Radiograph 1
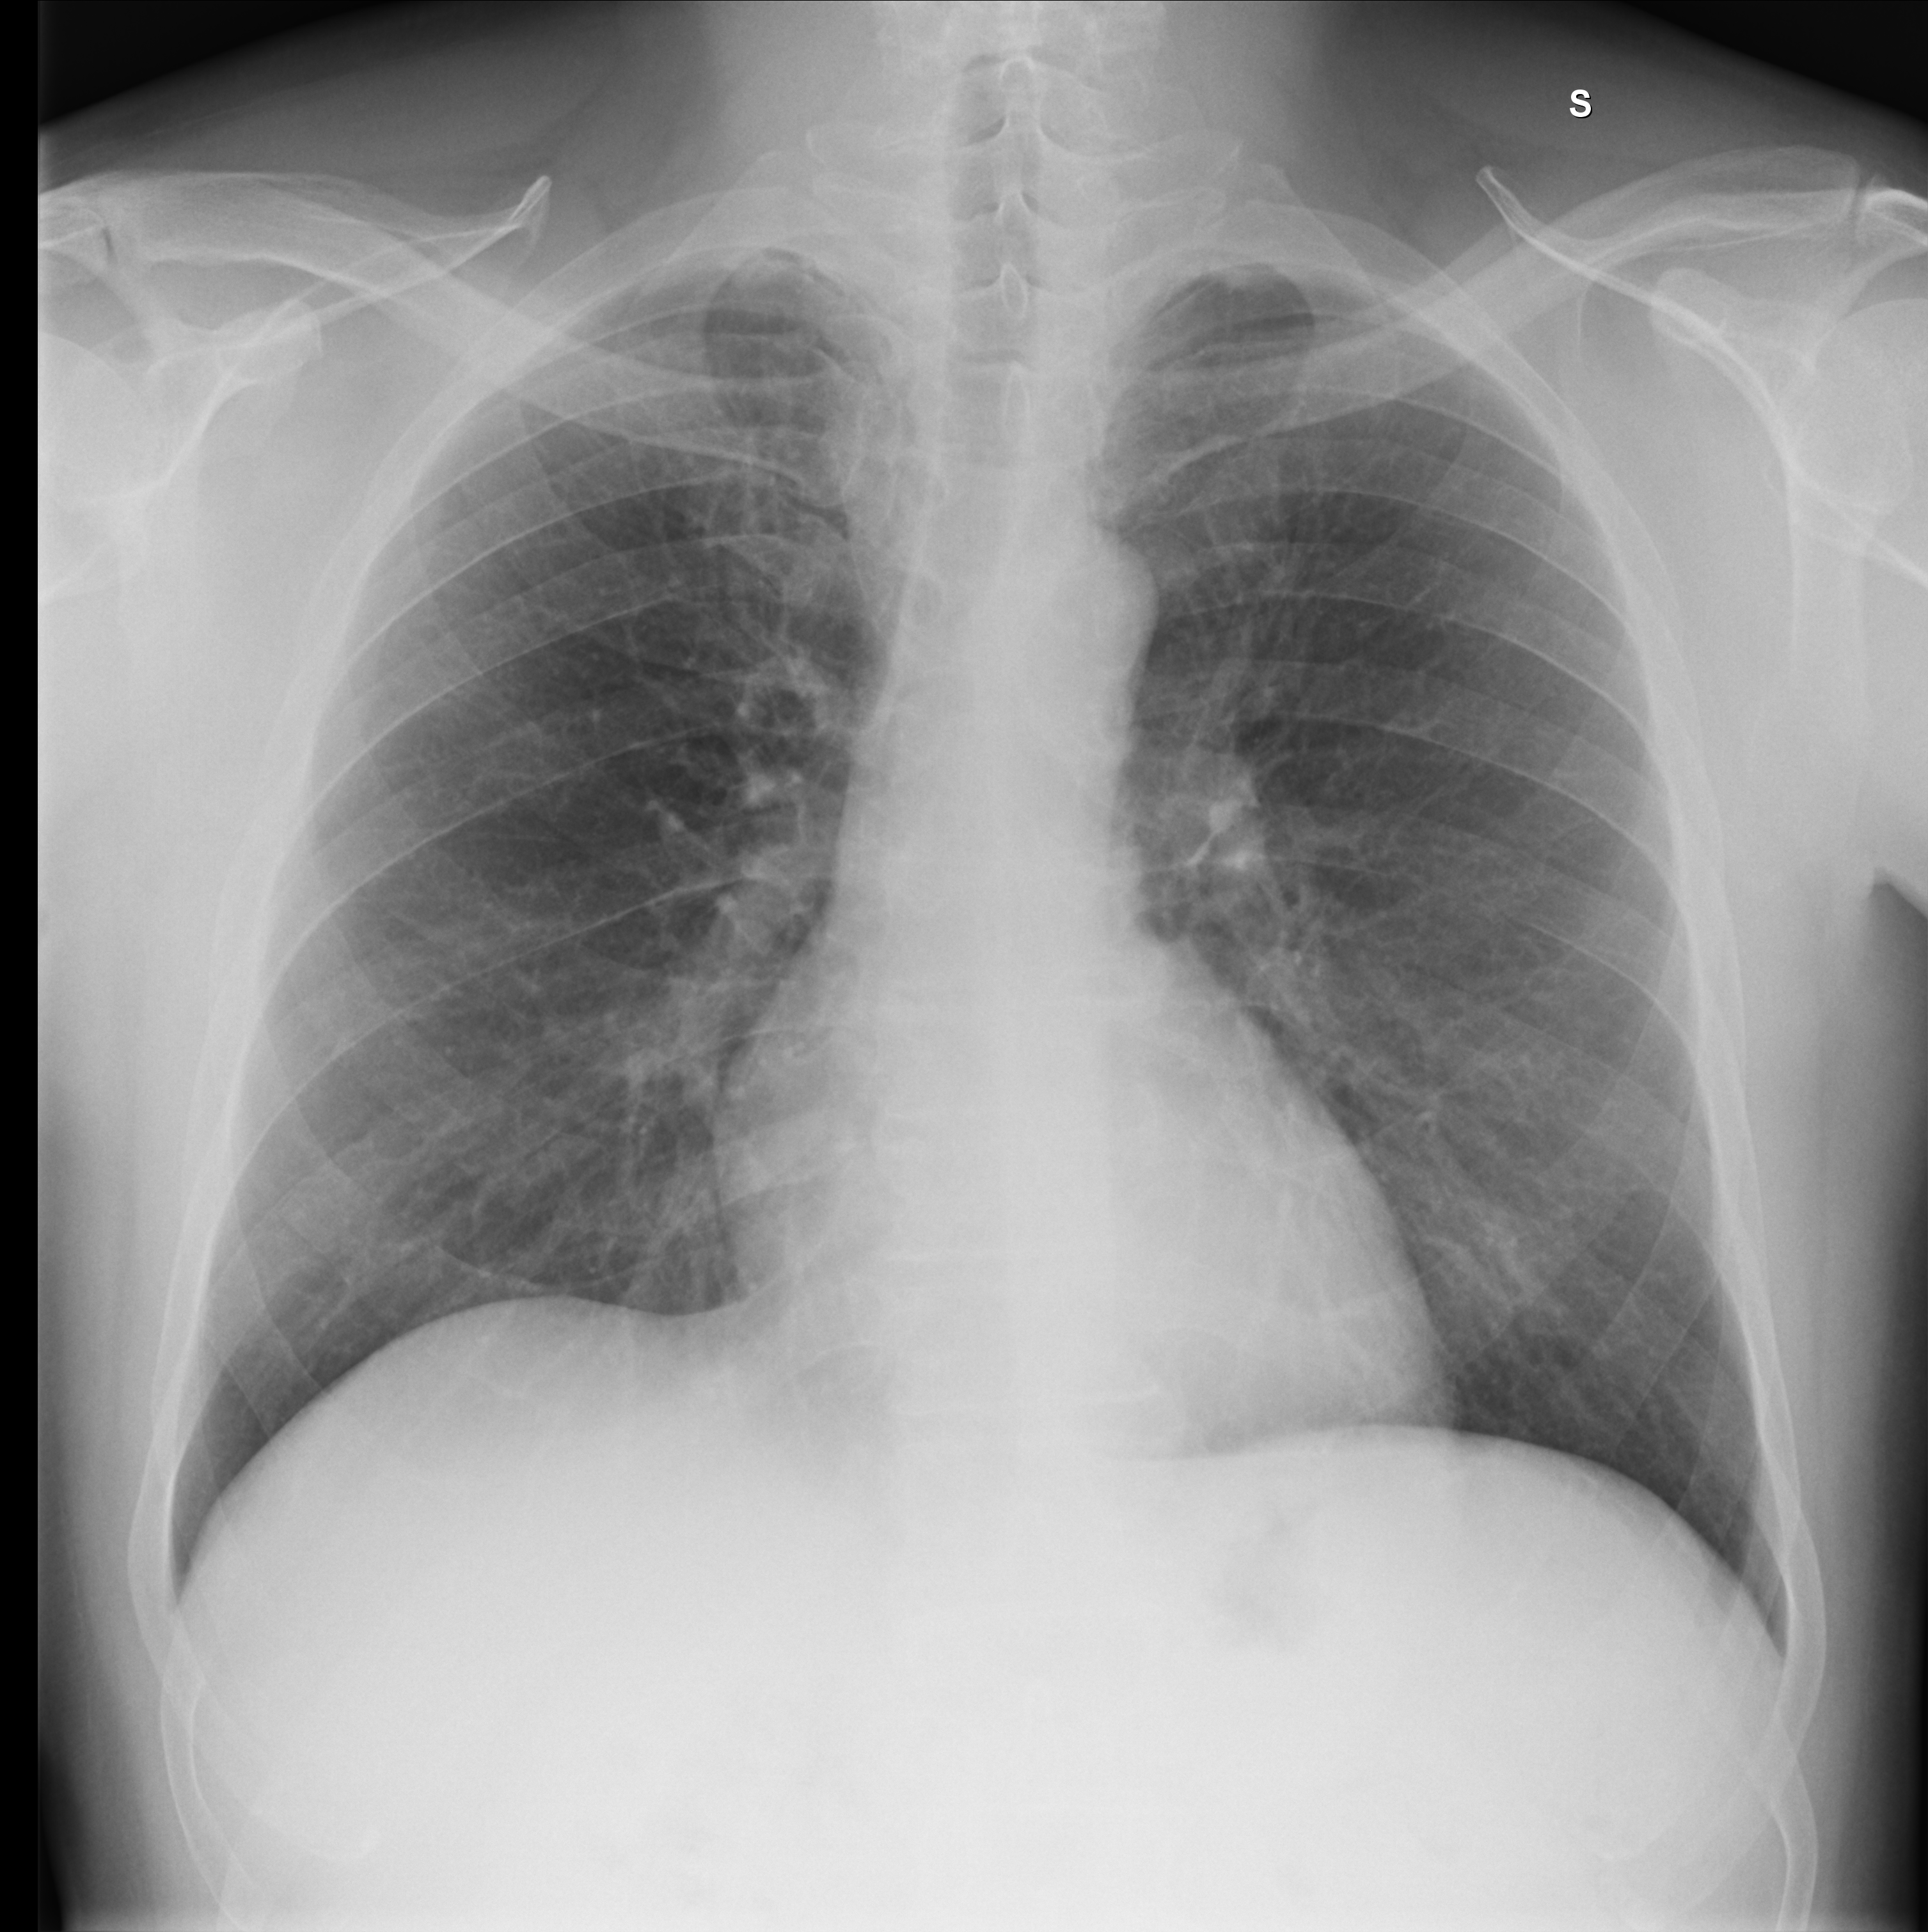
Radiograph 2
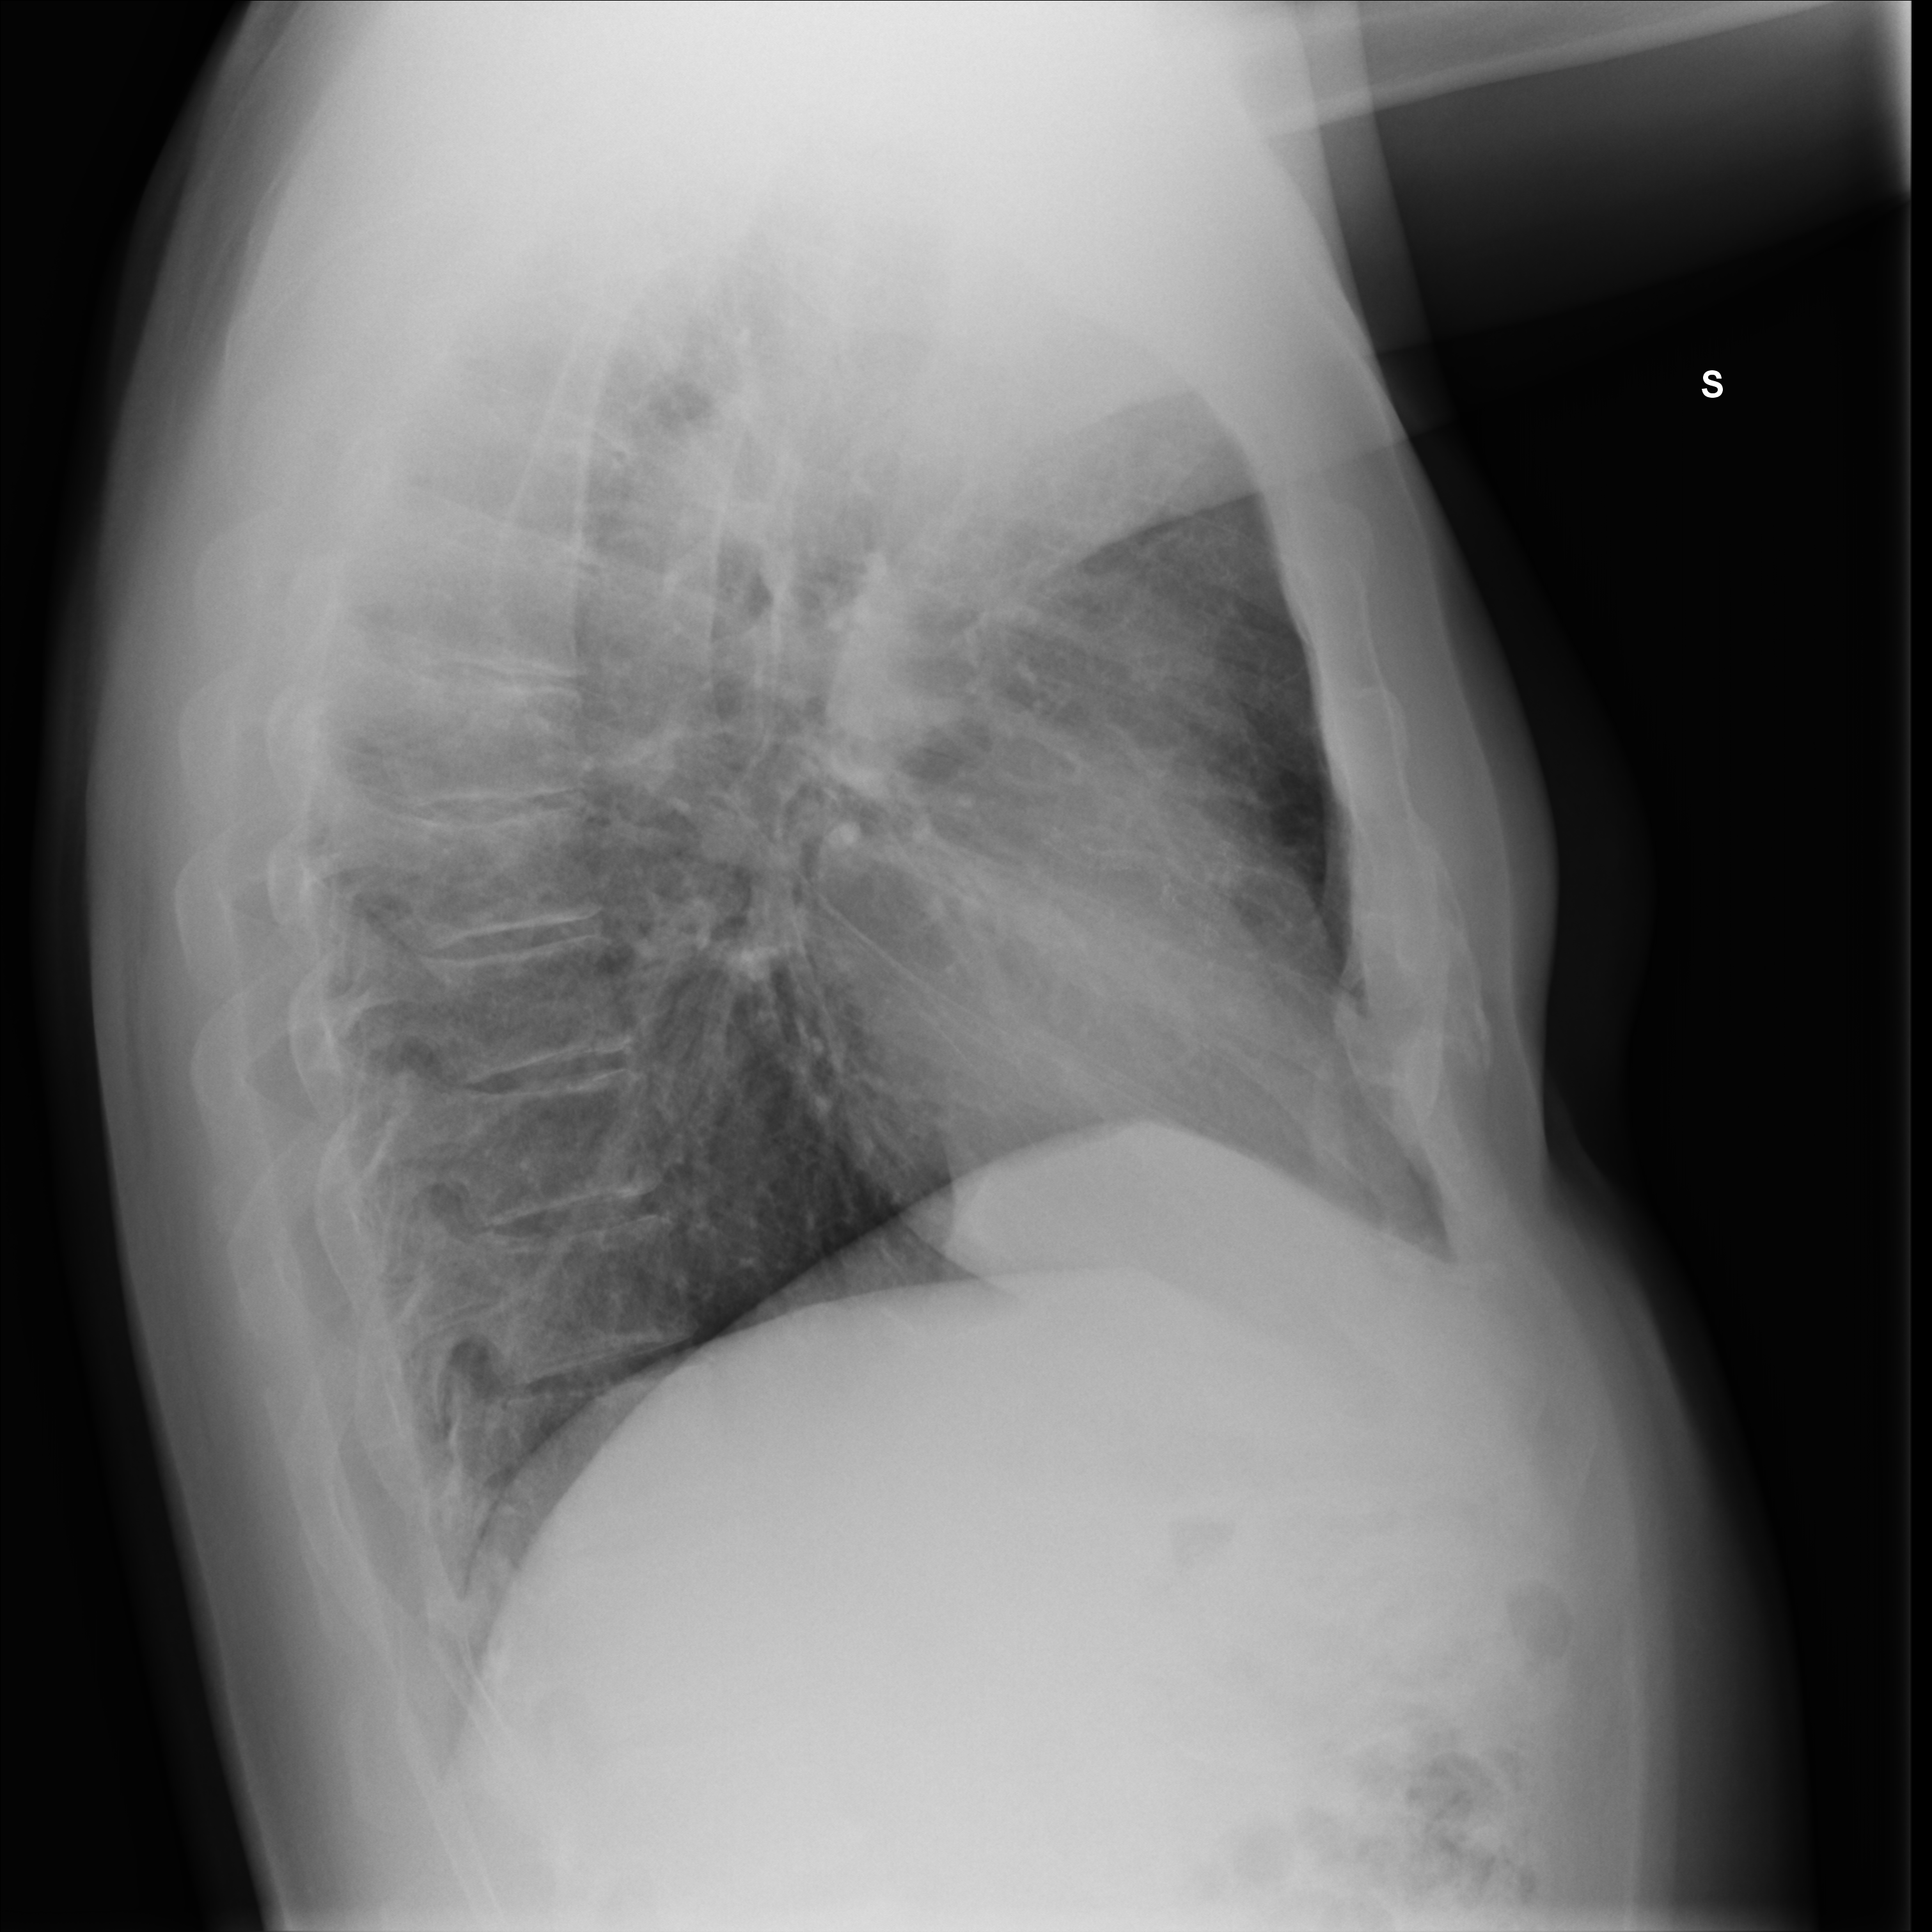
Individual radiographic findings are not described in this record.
Chest radiographs from one examination: PA (Radiograph 1), lateral (Radiograph 2).
LABORATORY (SARS-CoV-2, nasopharyngeal swab):
Negative.
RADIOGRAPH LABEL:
No apparent lung finding recorded.